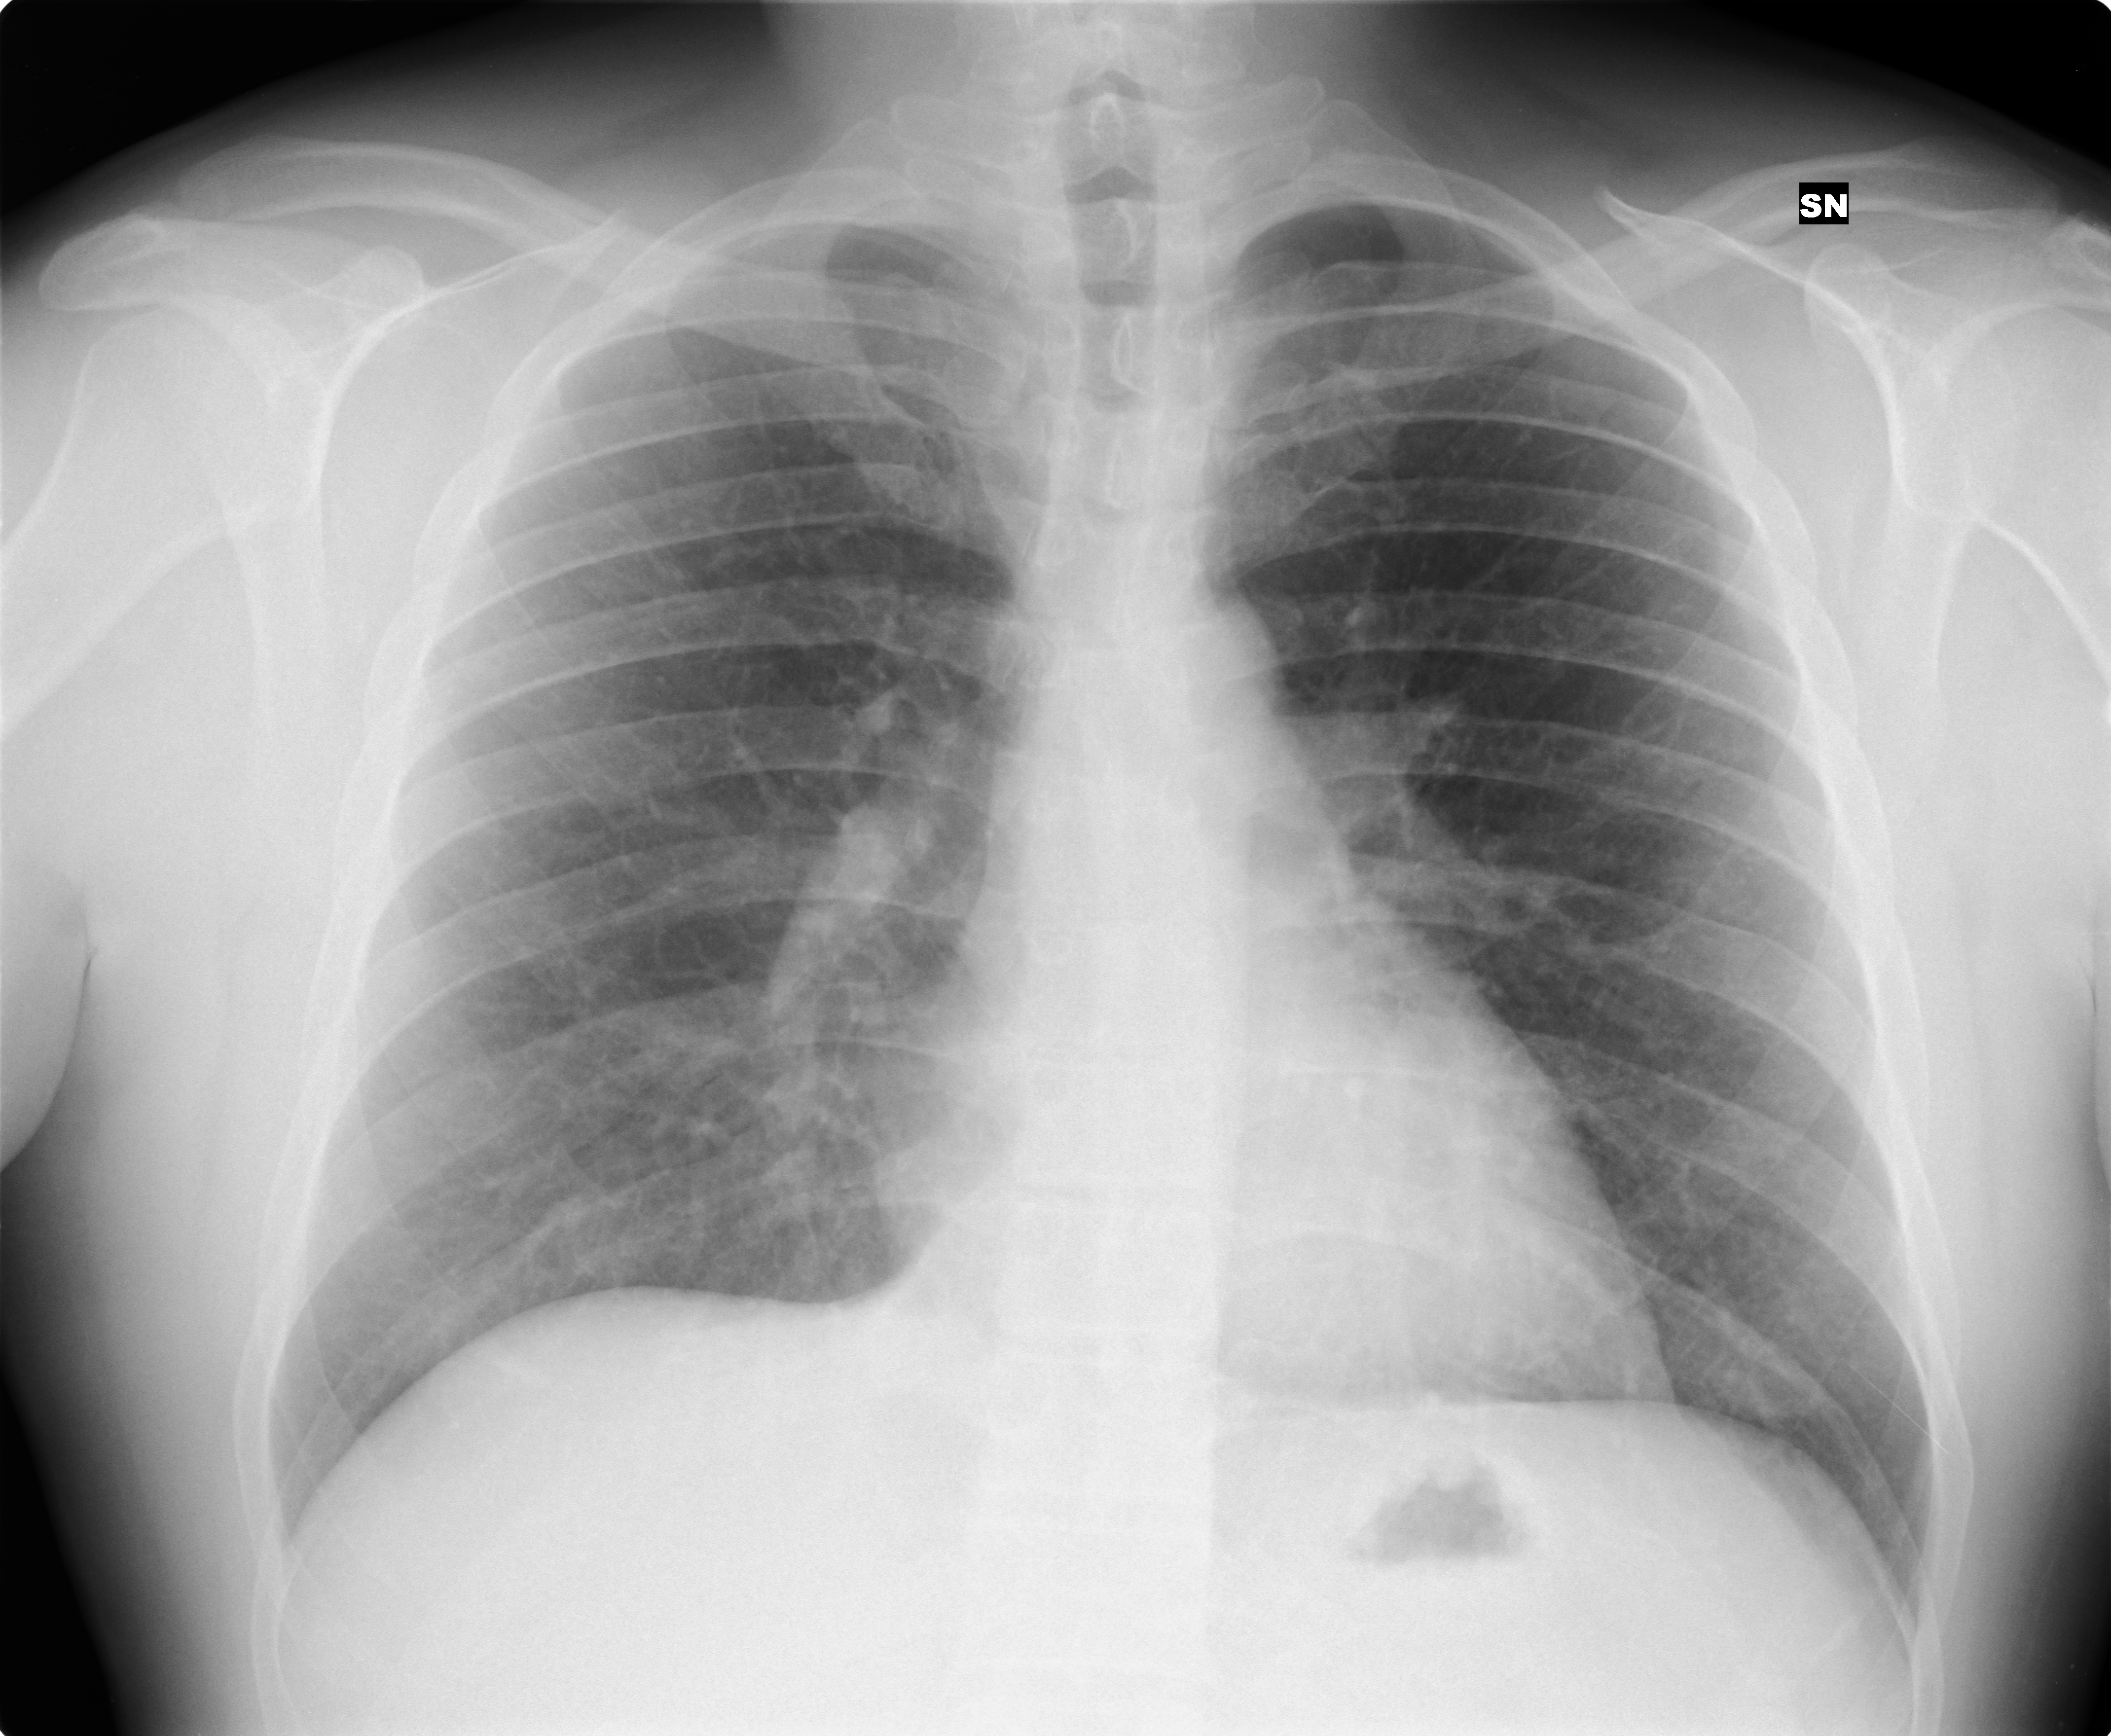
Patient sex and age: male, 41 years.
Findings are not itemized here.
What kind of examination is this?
Plain film of the chest.
The patient tested positive for COVID-19 on a nasopharyngeal swab.
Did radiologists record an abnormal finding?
No. Radiologists classed the examination as showing no apparent lung pathology.